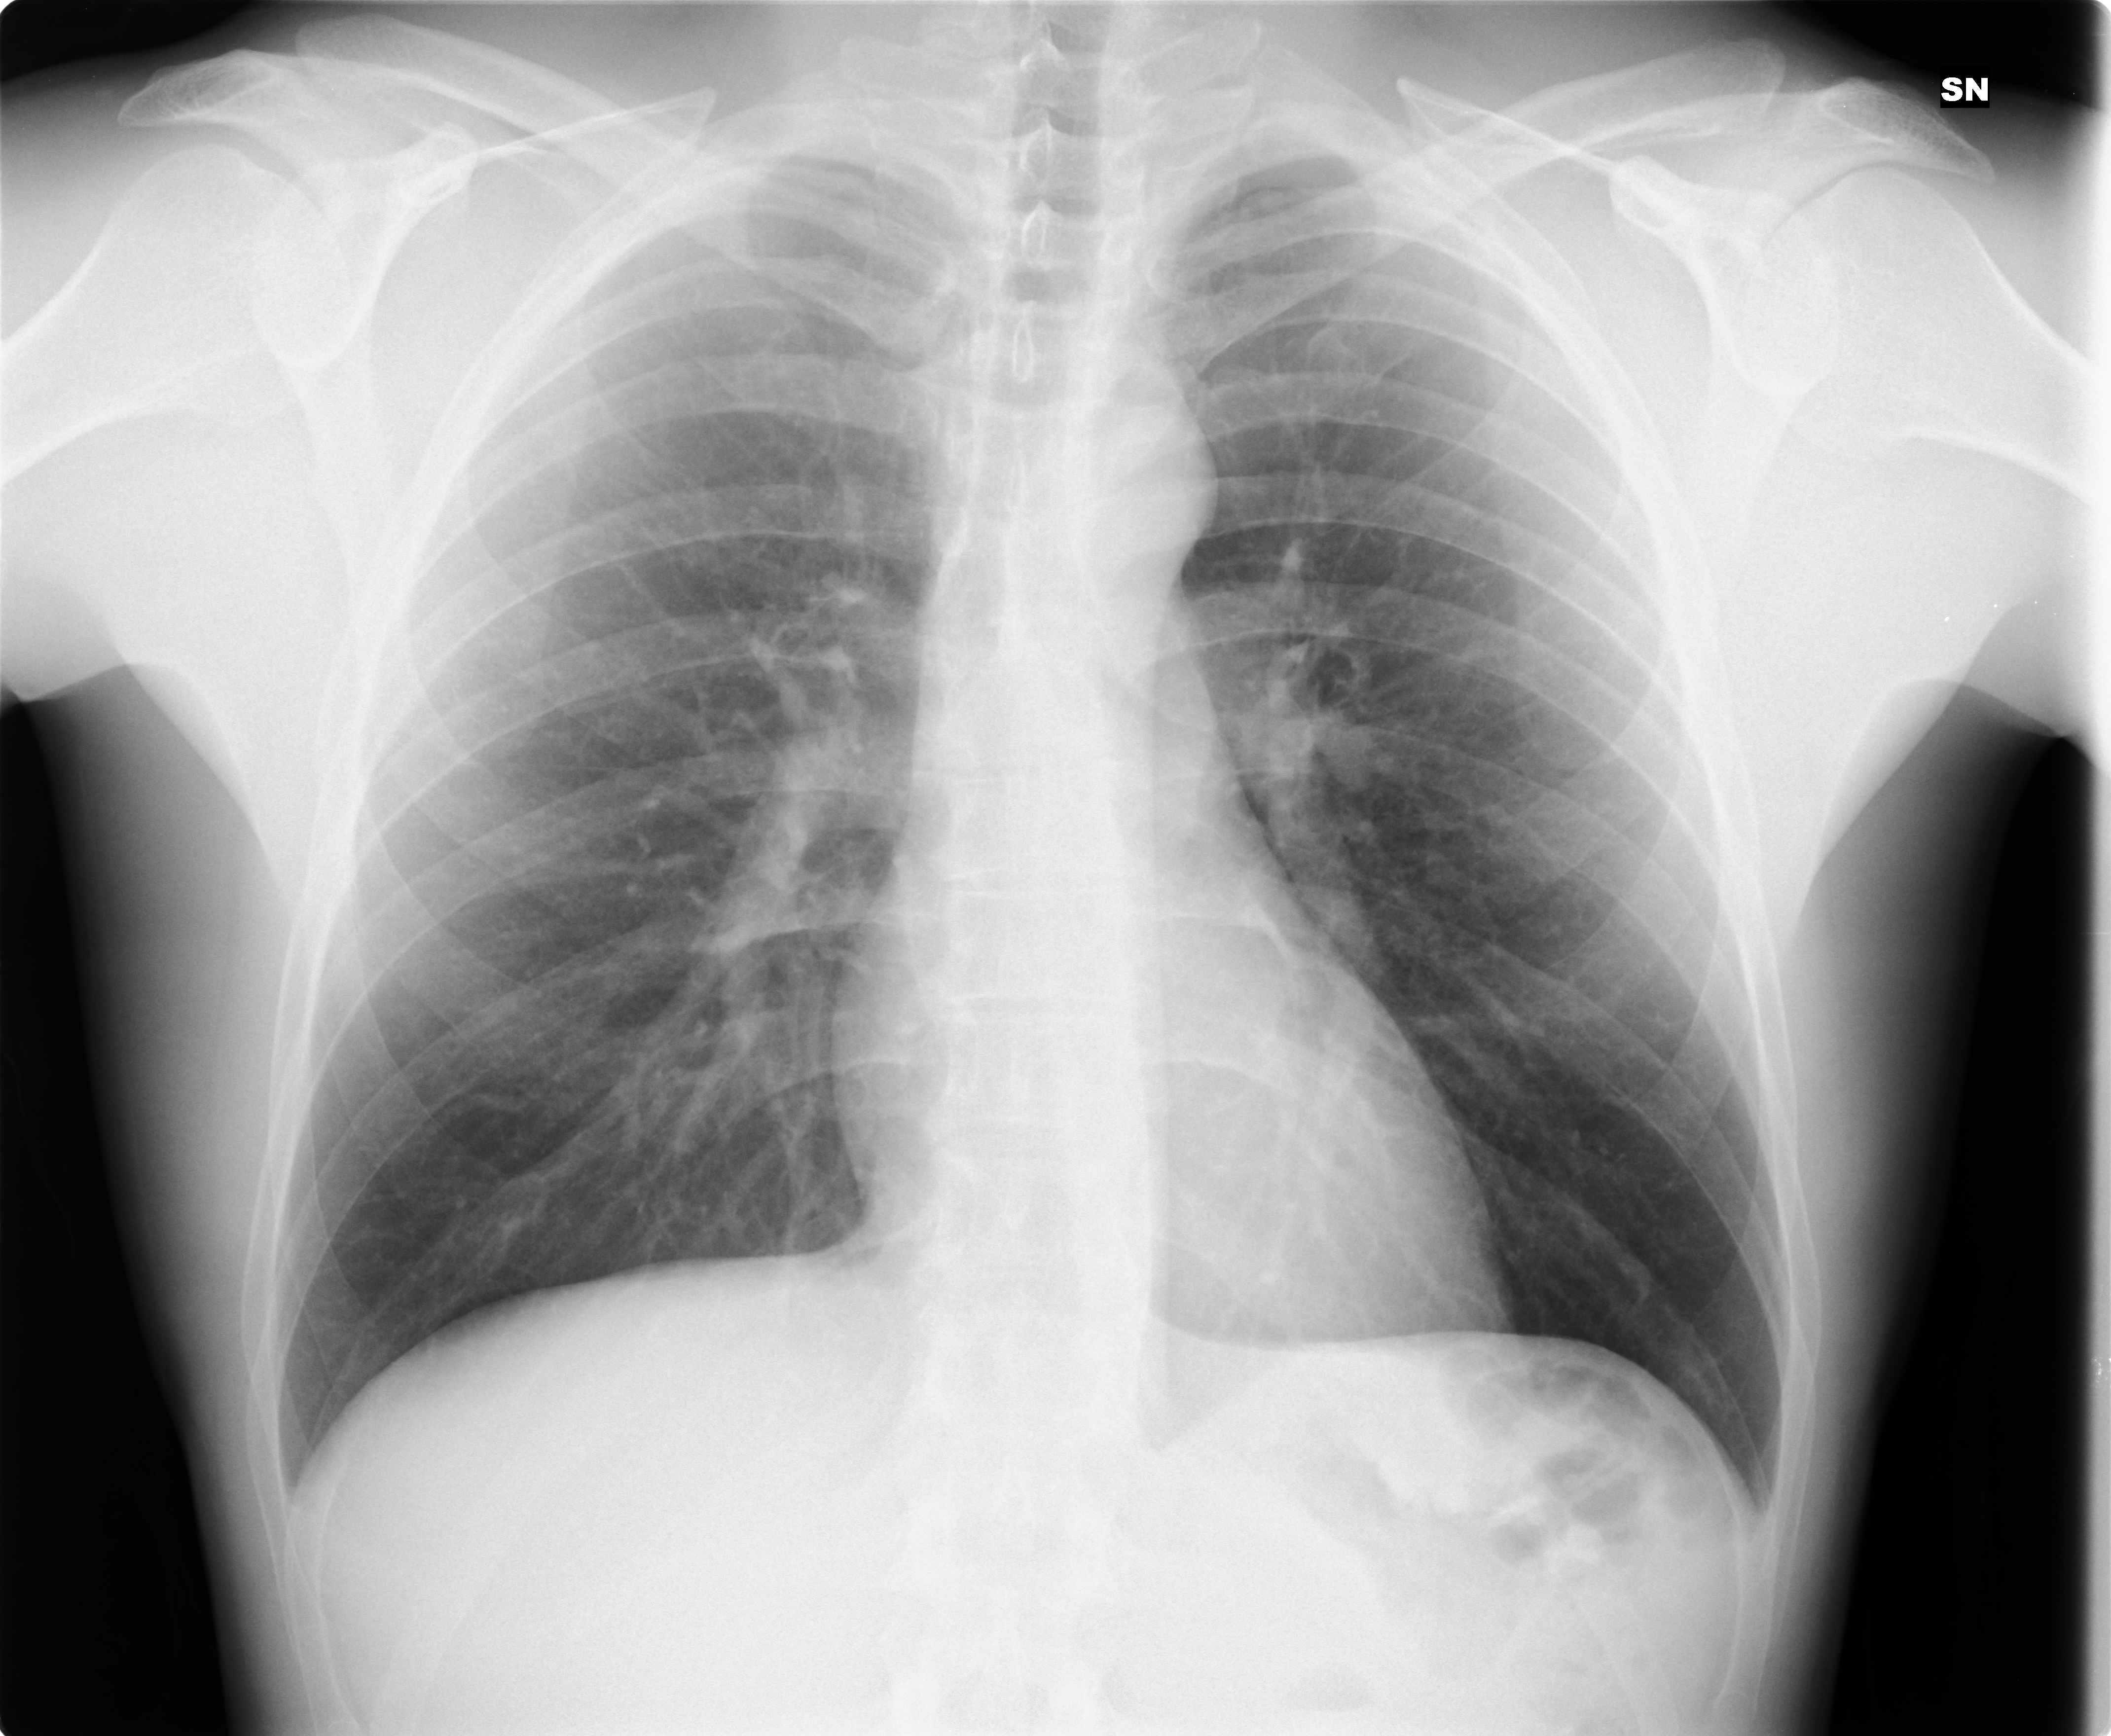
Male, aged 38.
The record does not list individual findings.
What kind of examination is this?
This is a radiograph of the chest.
The patient's COVID-19 swab test came back positive.
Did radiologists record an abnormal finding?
No. Review by radiologists found no apparent lung pathology.